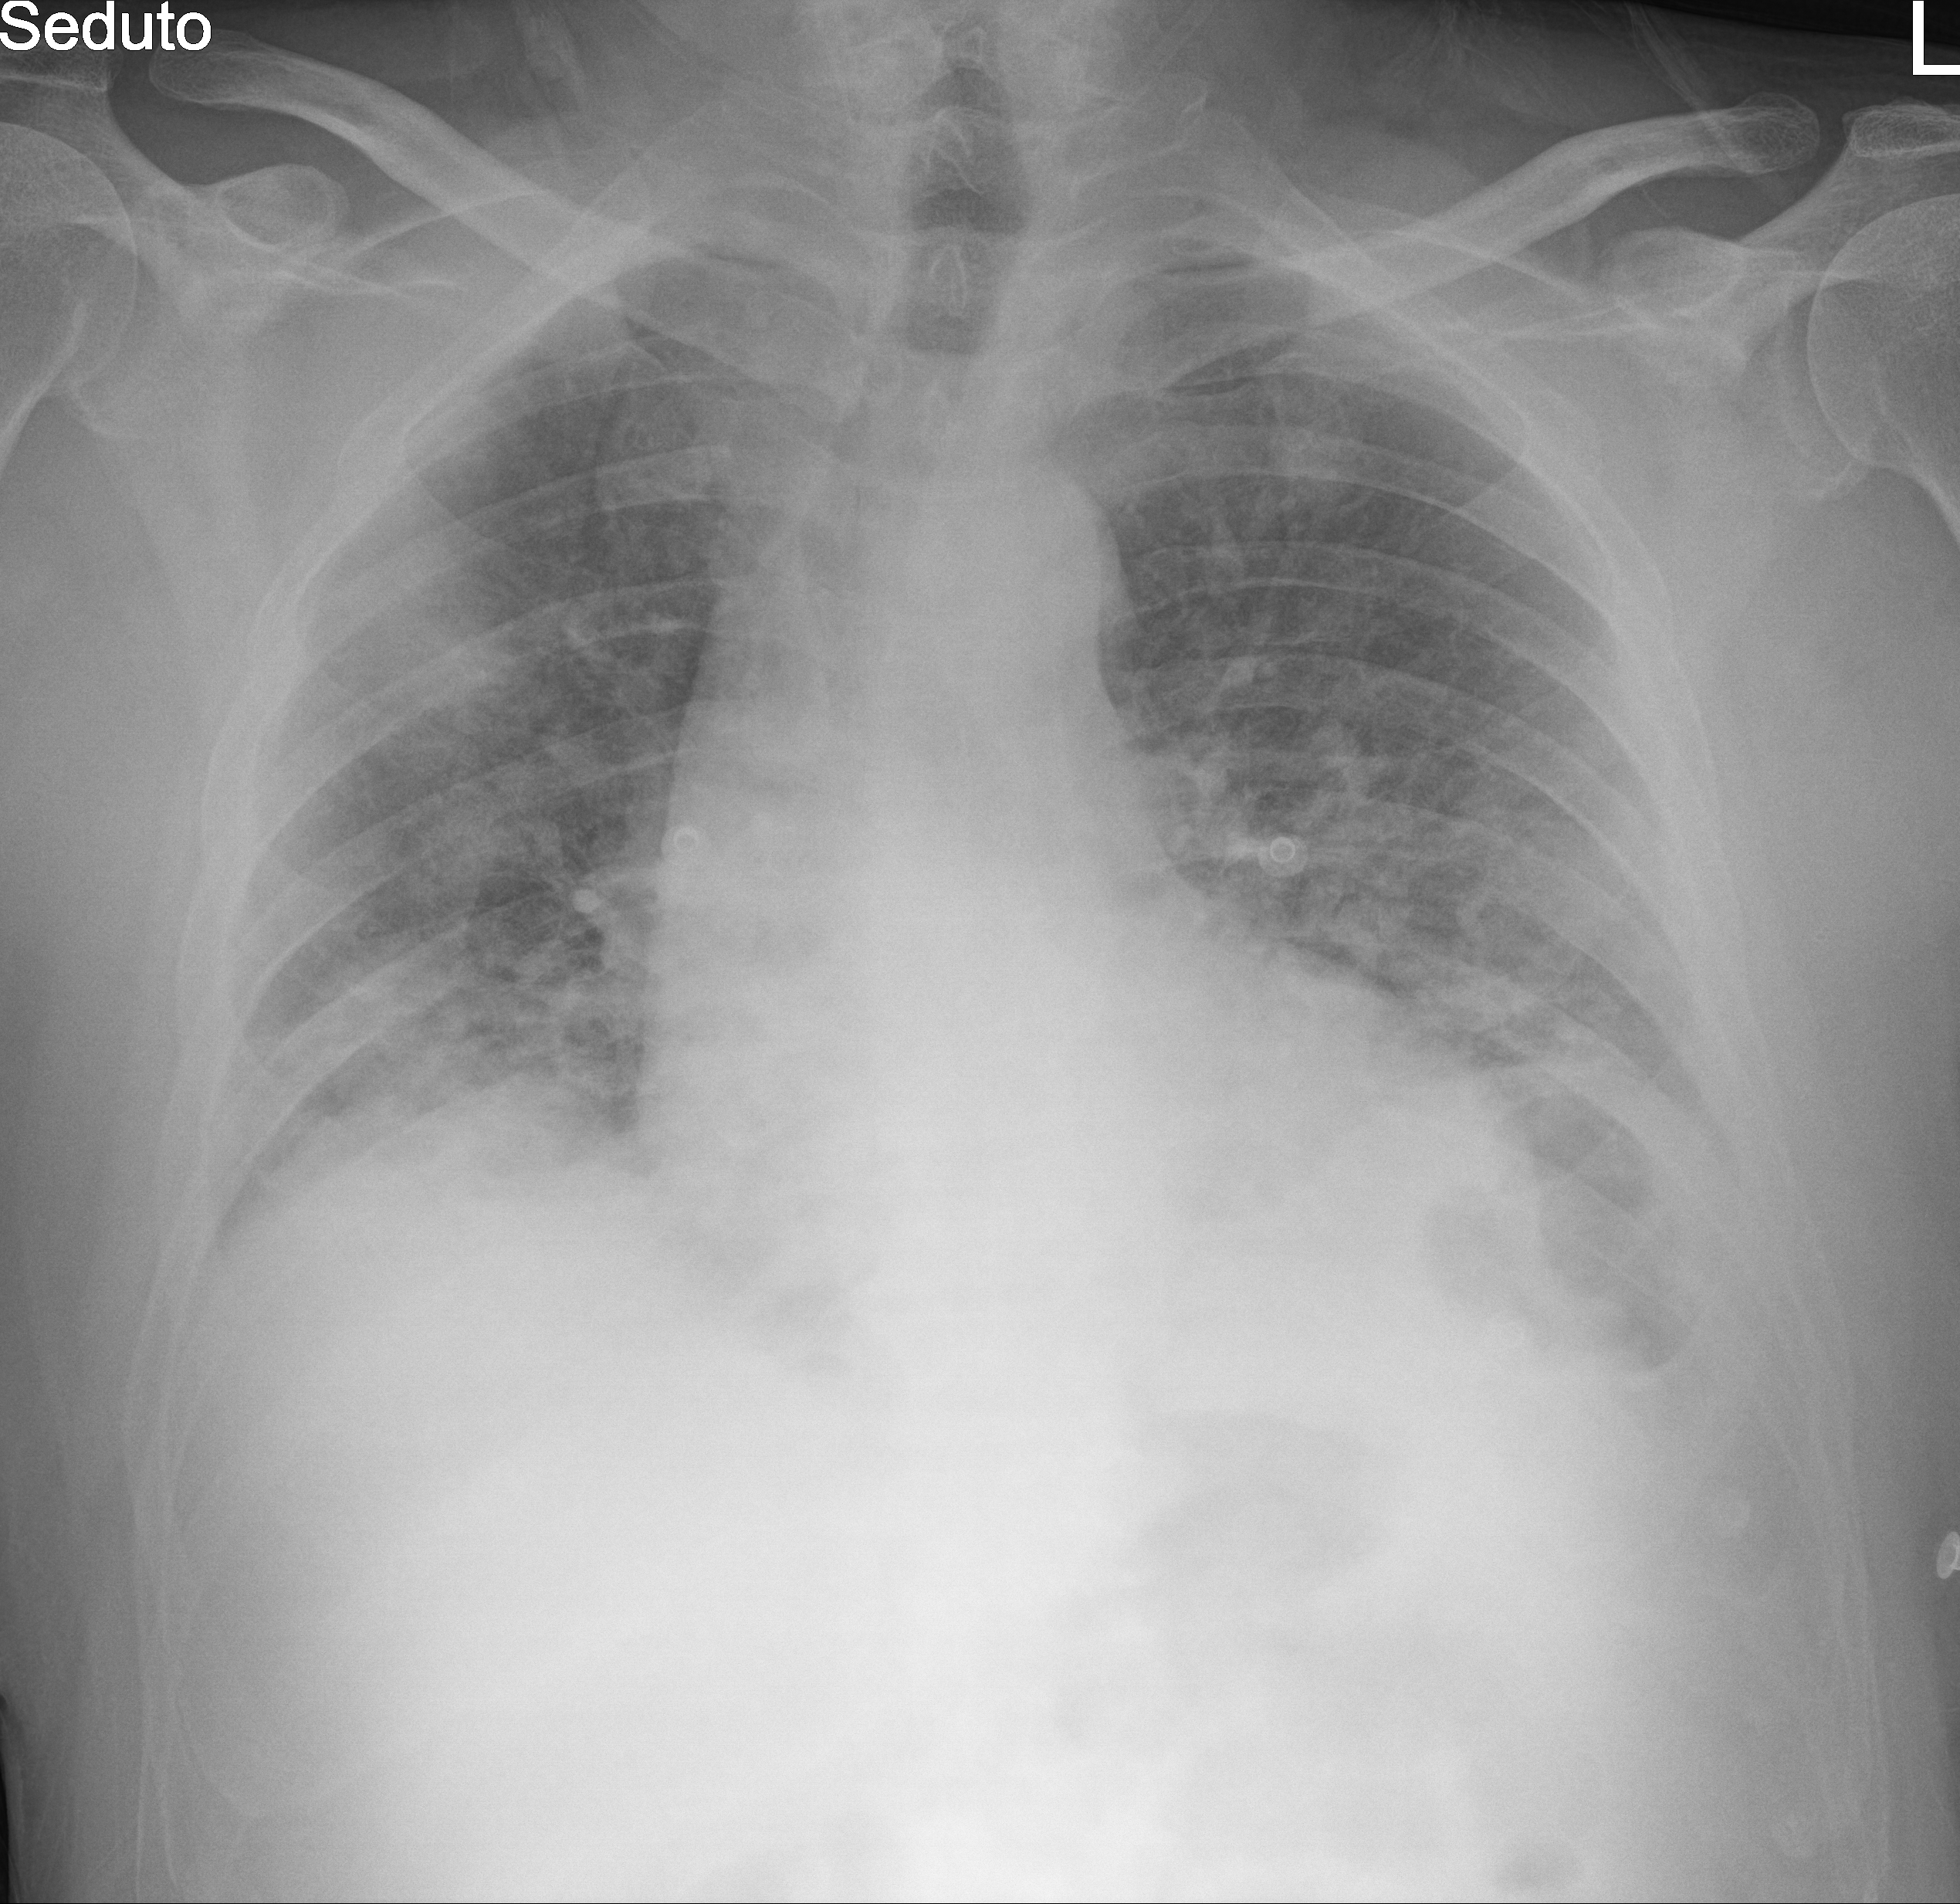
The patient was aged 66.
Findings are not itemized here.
{
  "study": "chest X-ray",
  "view": "AP (anteroposterior)",
  "patient_sex": "male",
  "sars_cov_2_swab": "positive"
}